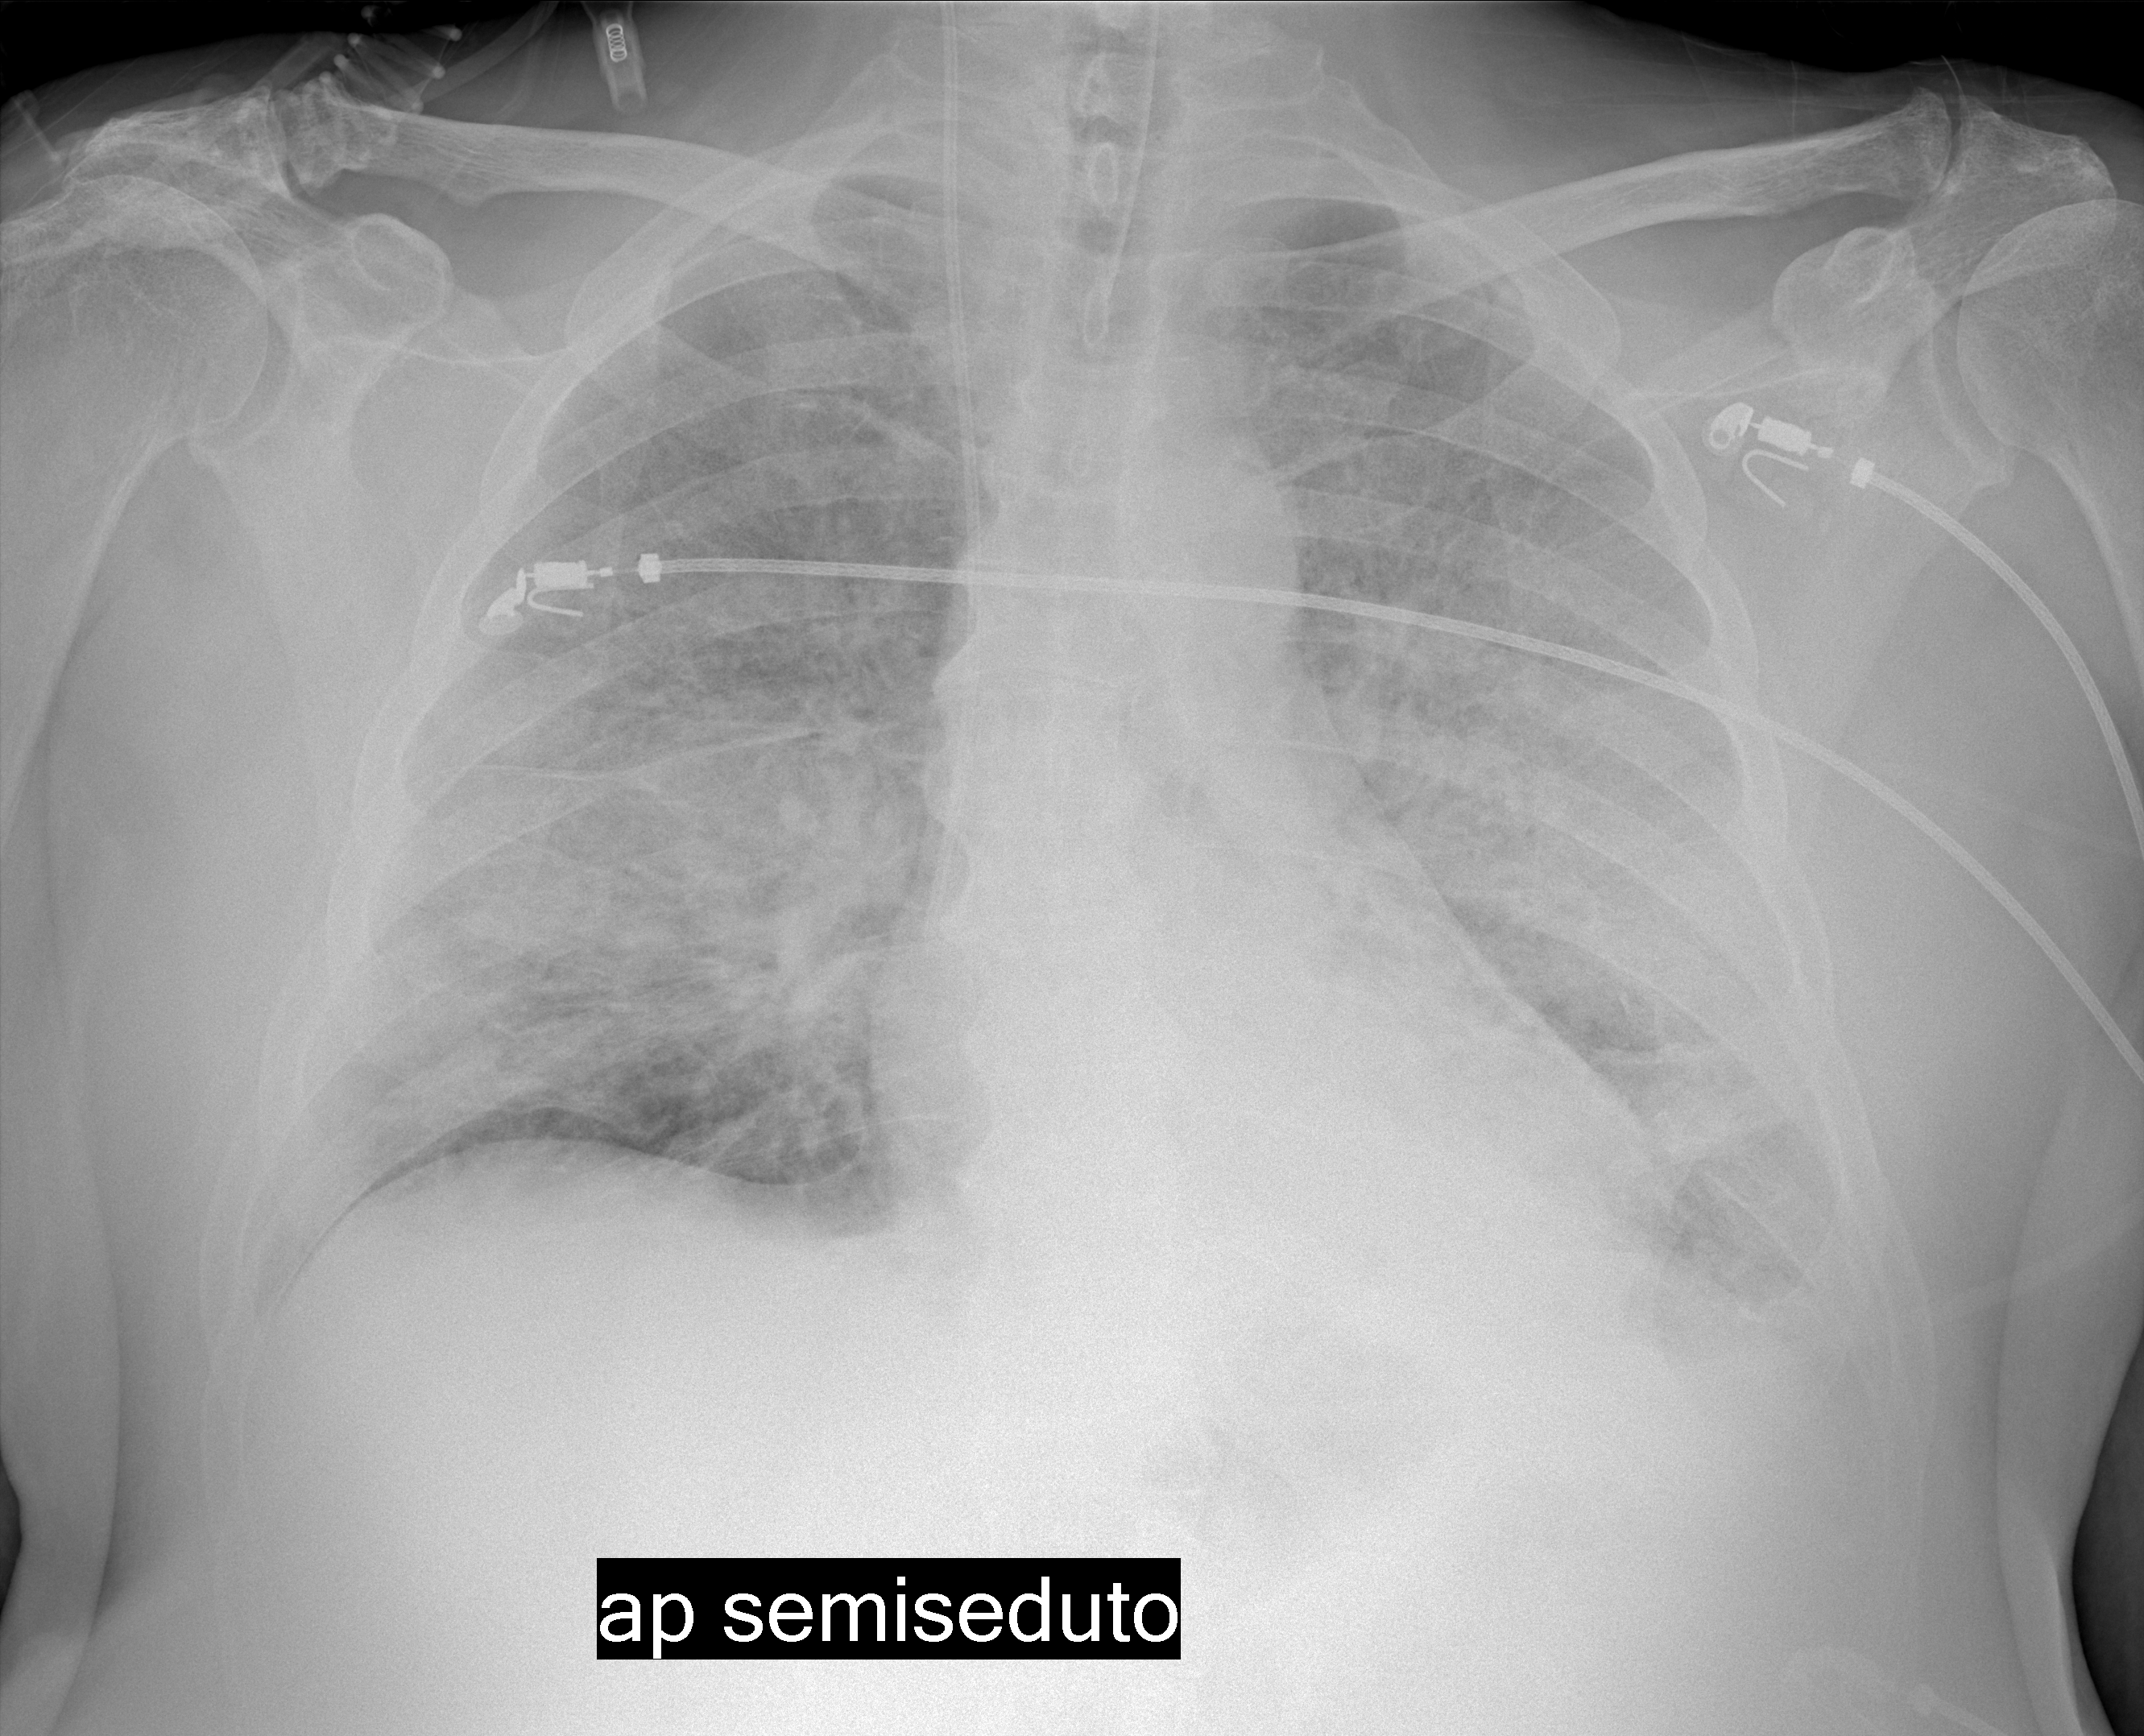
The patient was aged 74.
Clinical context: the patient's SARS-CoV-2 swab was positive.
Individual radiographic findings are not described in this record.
{"exam": "chest radiograph", "sex": "male", "radiologist_review": "radiological finding recorded"}